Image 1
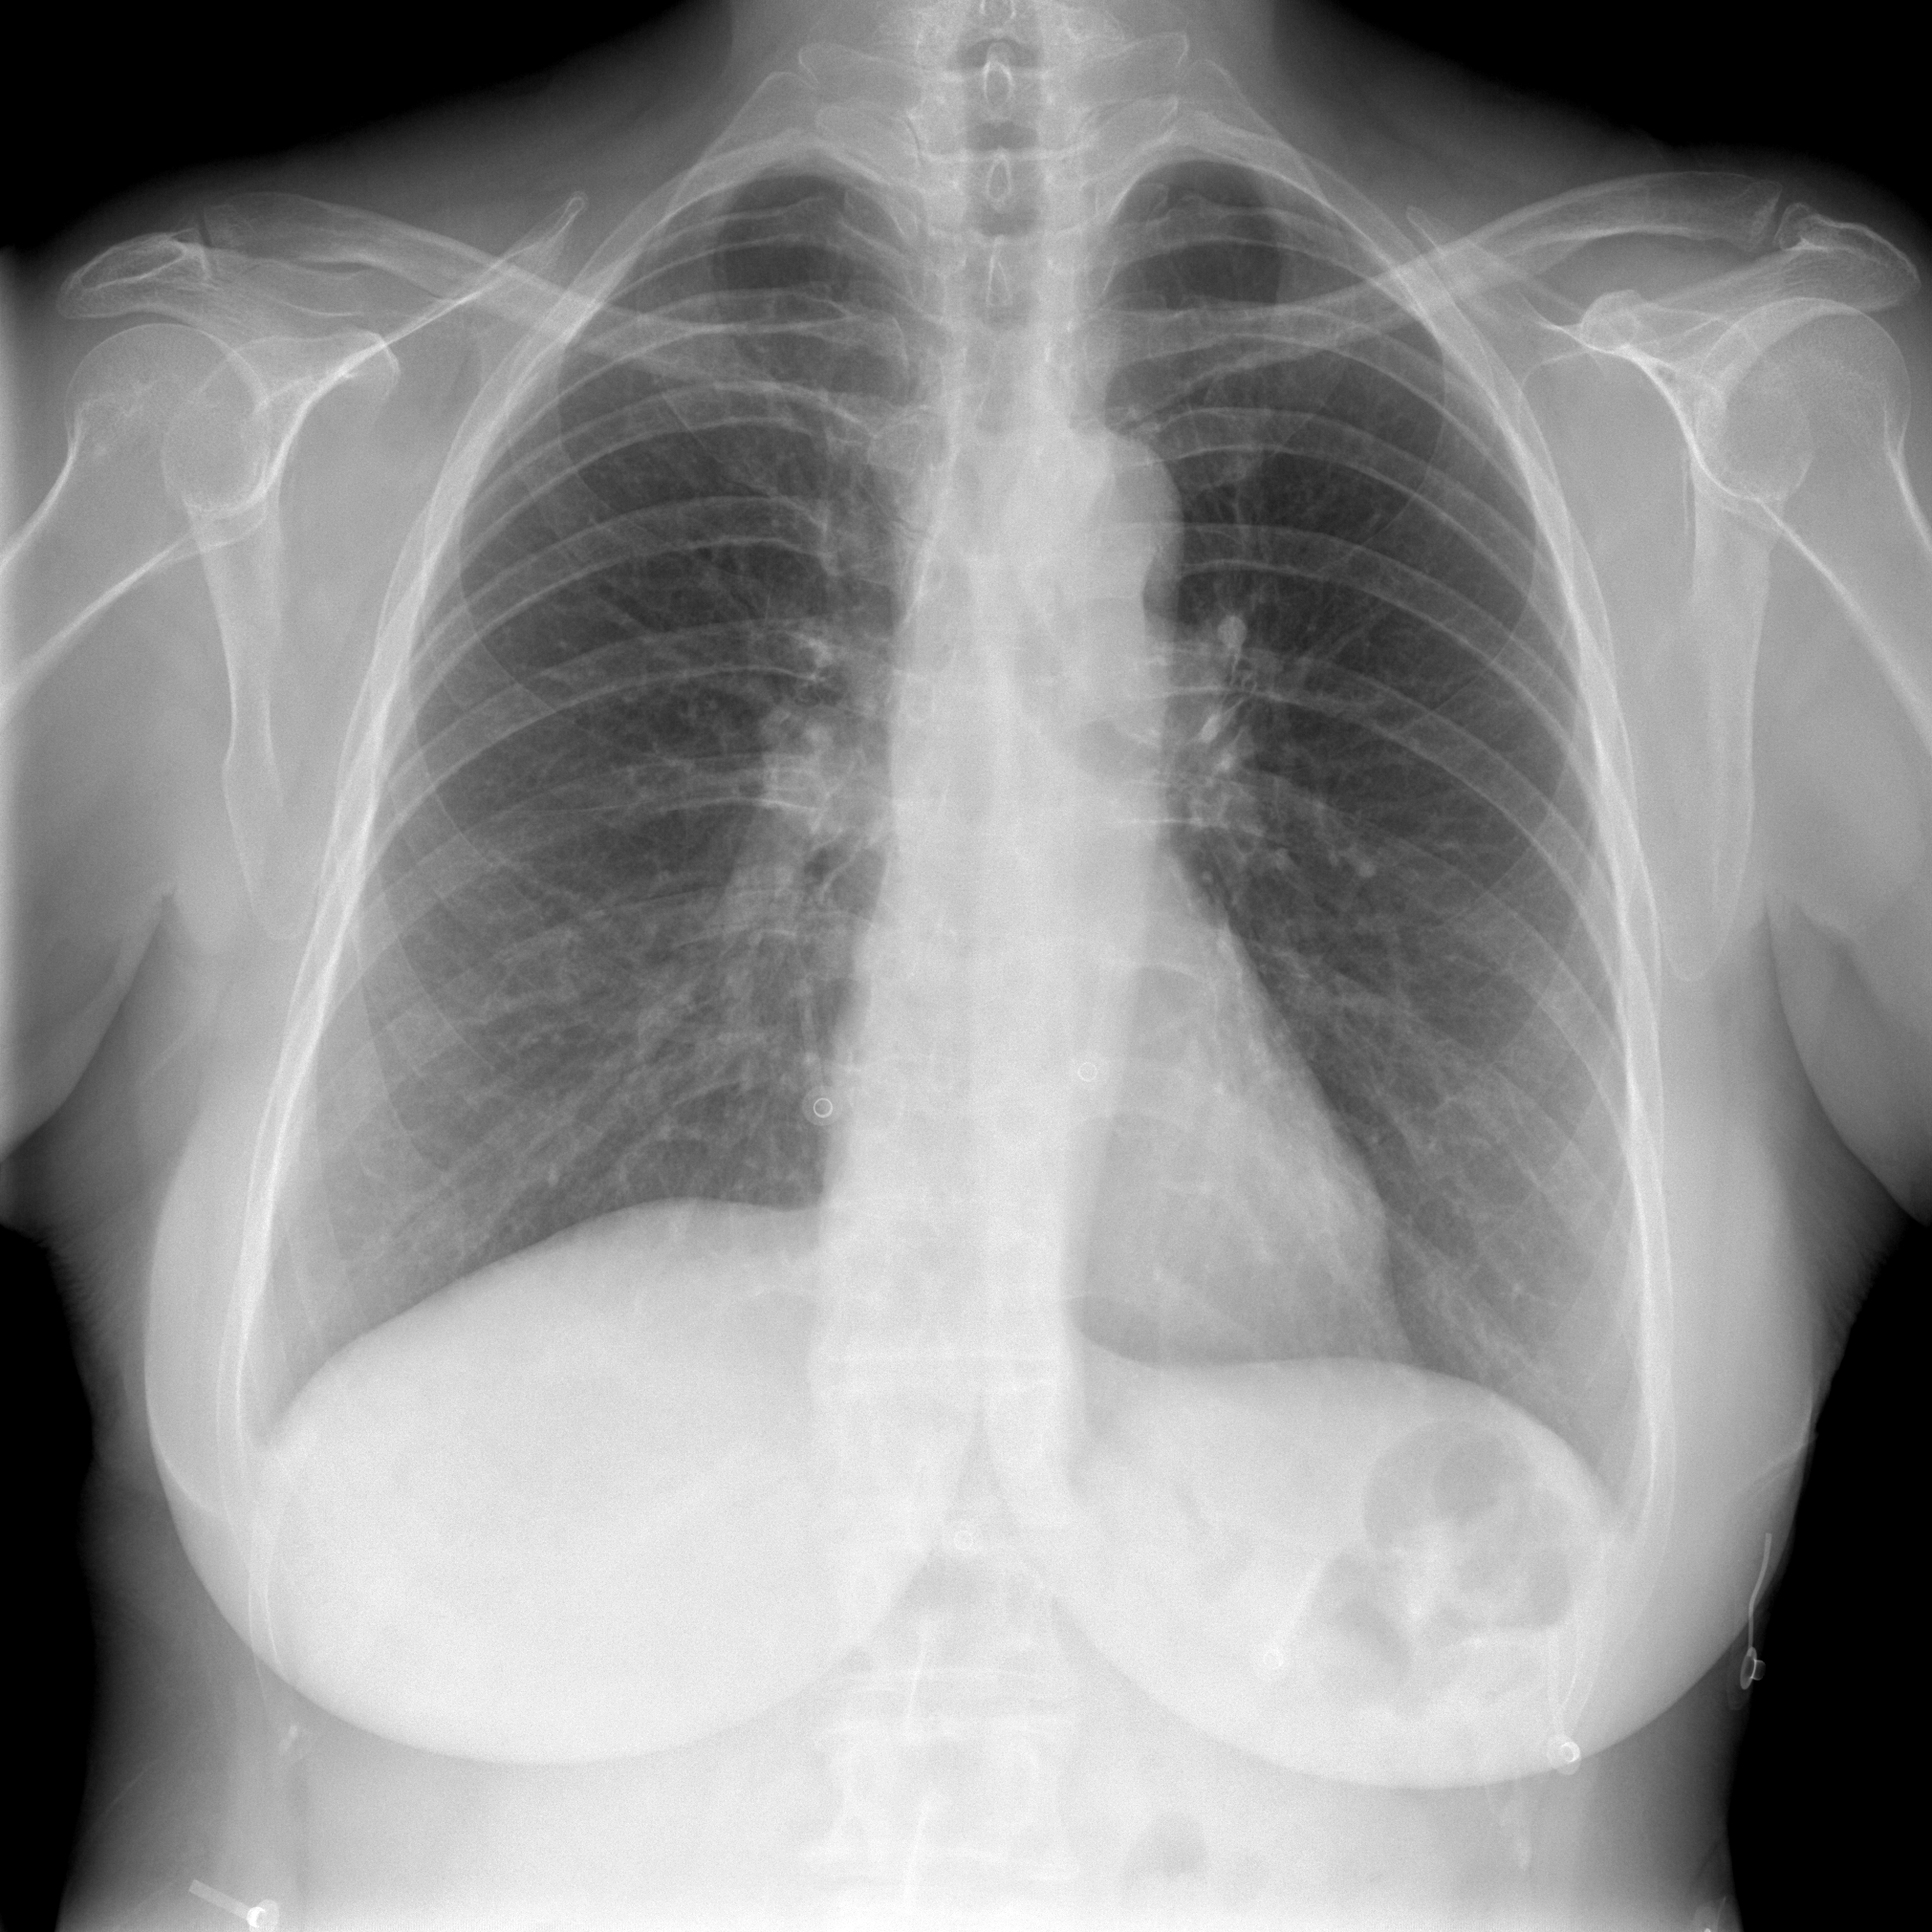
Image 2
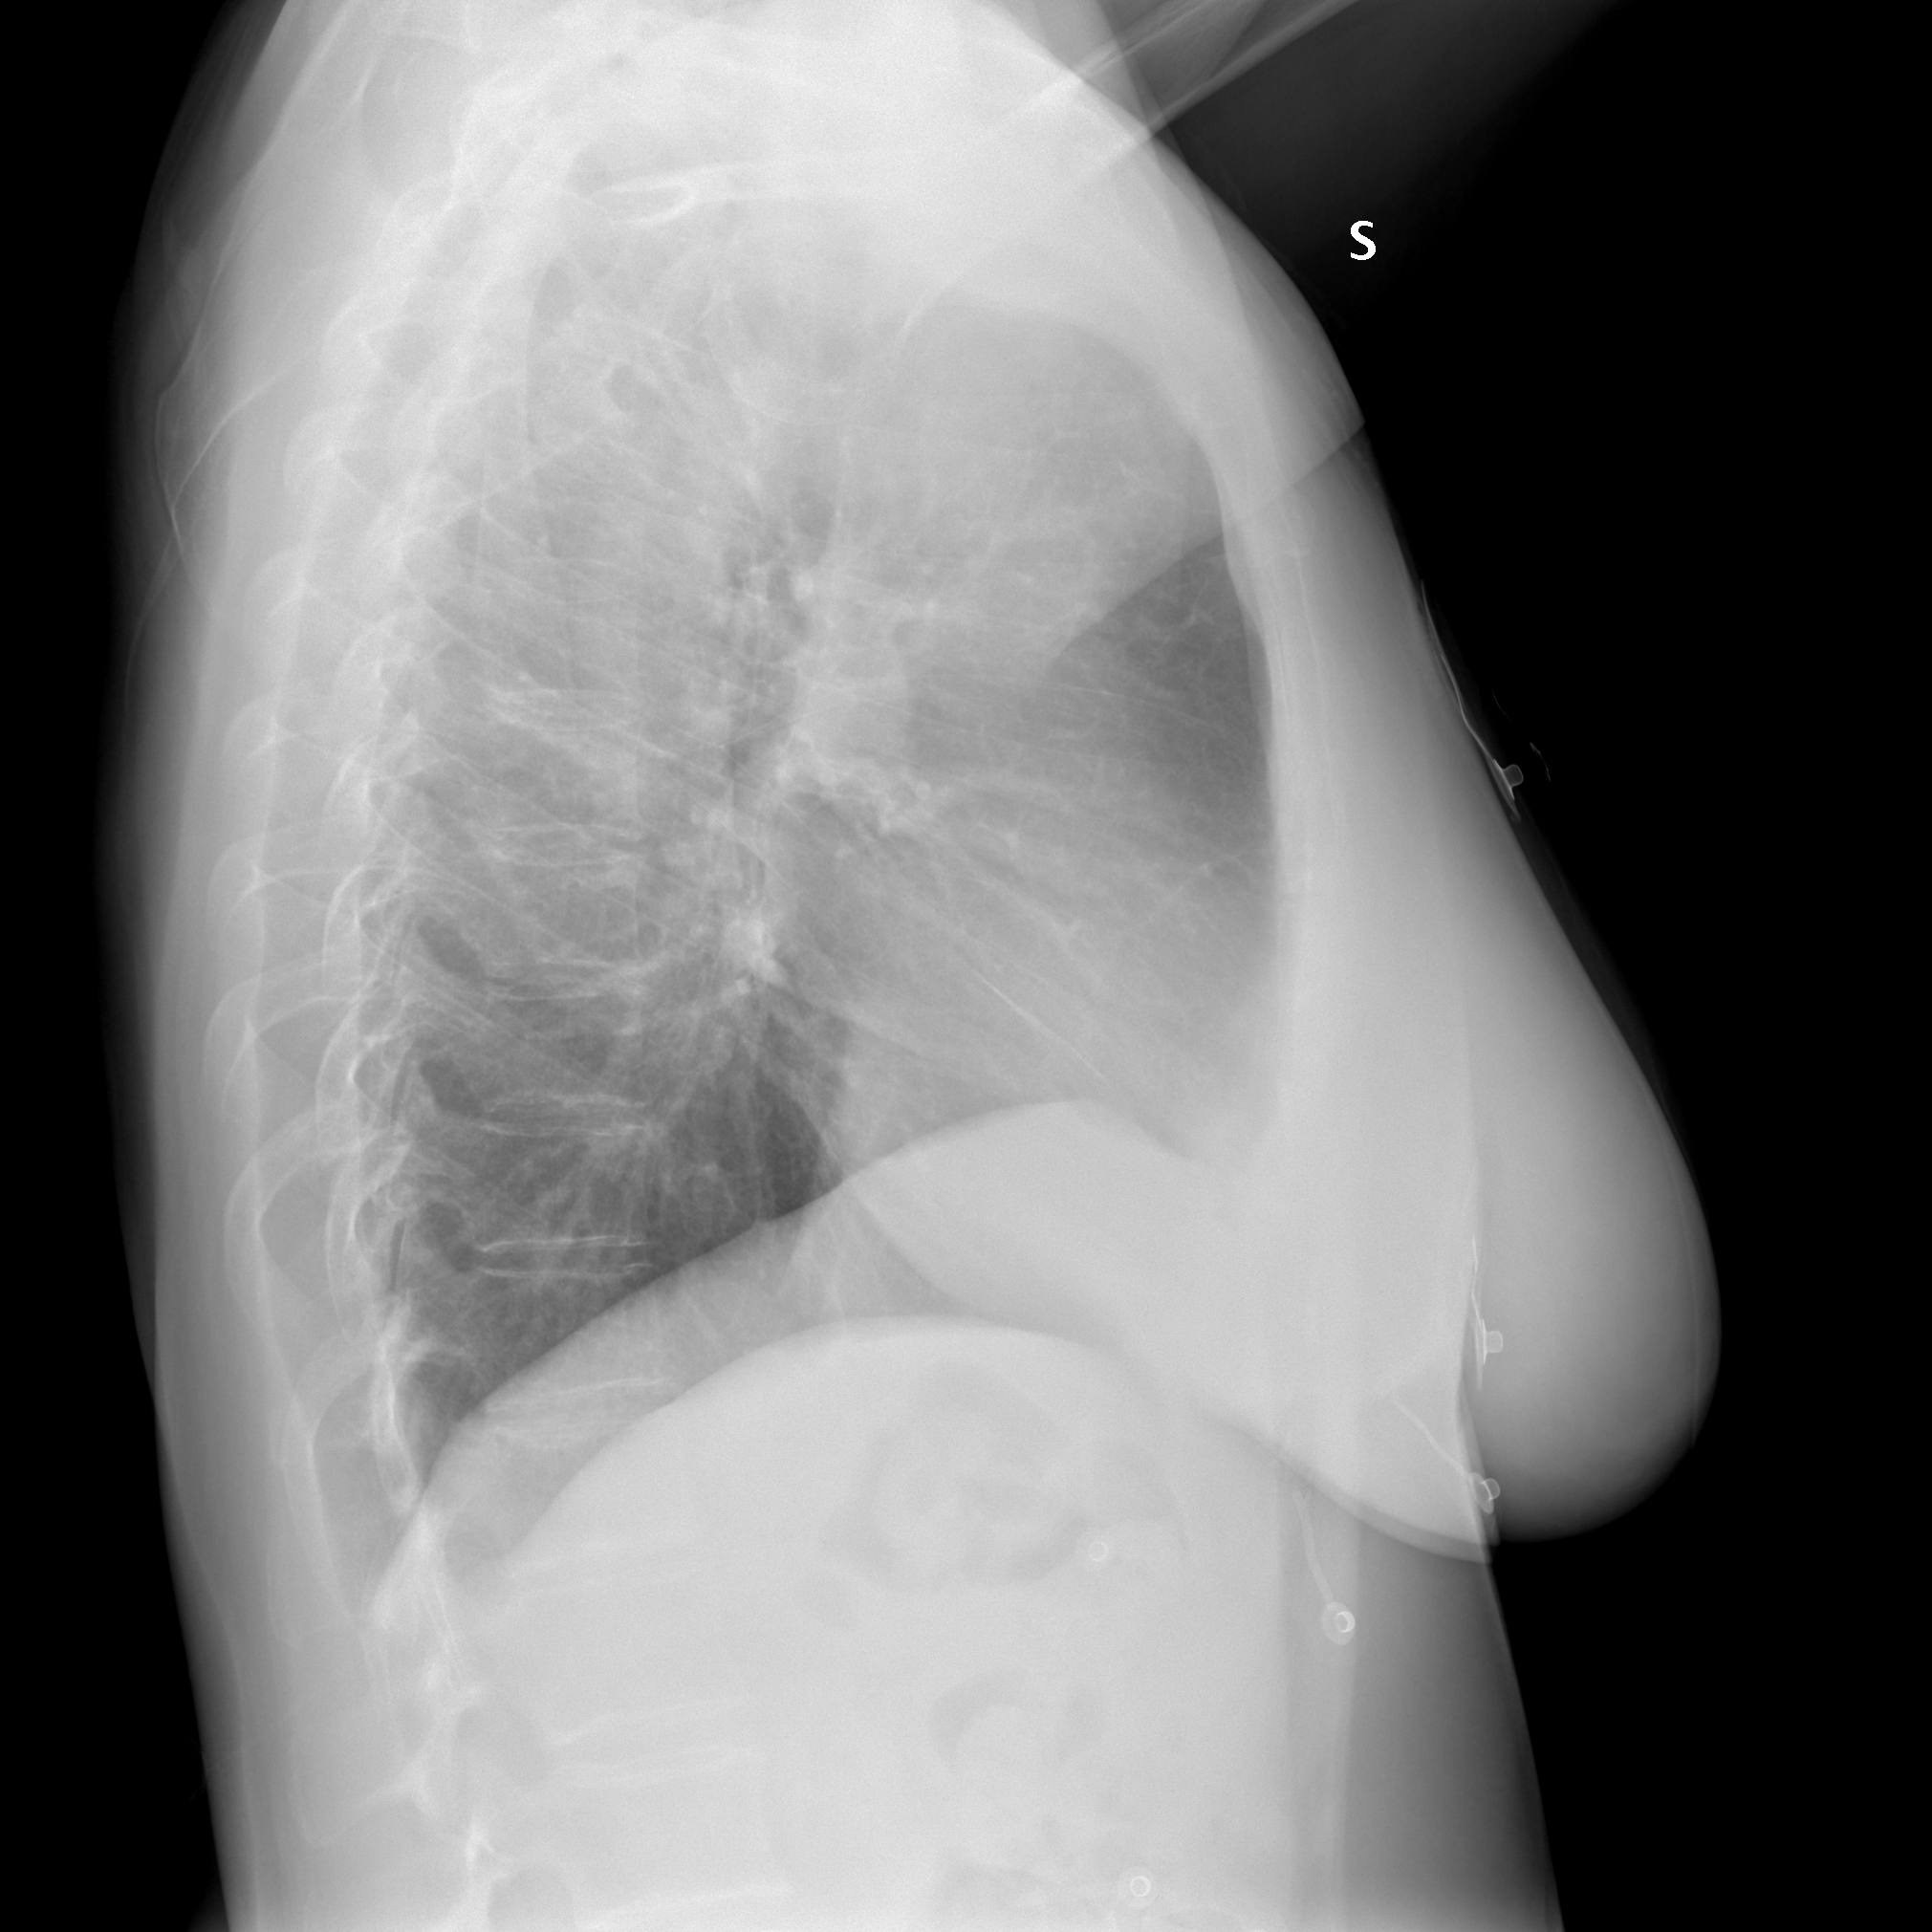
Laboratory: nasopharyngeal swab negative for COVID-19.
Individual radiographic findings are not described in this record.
Examination: chest radiography. Views: PA (Image 1), lateral (Image 2).
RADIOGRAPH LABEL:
No apparent lung finding recorded.